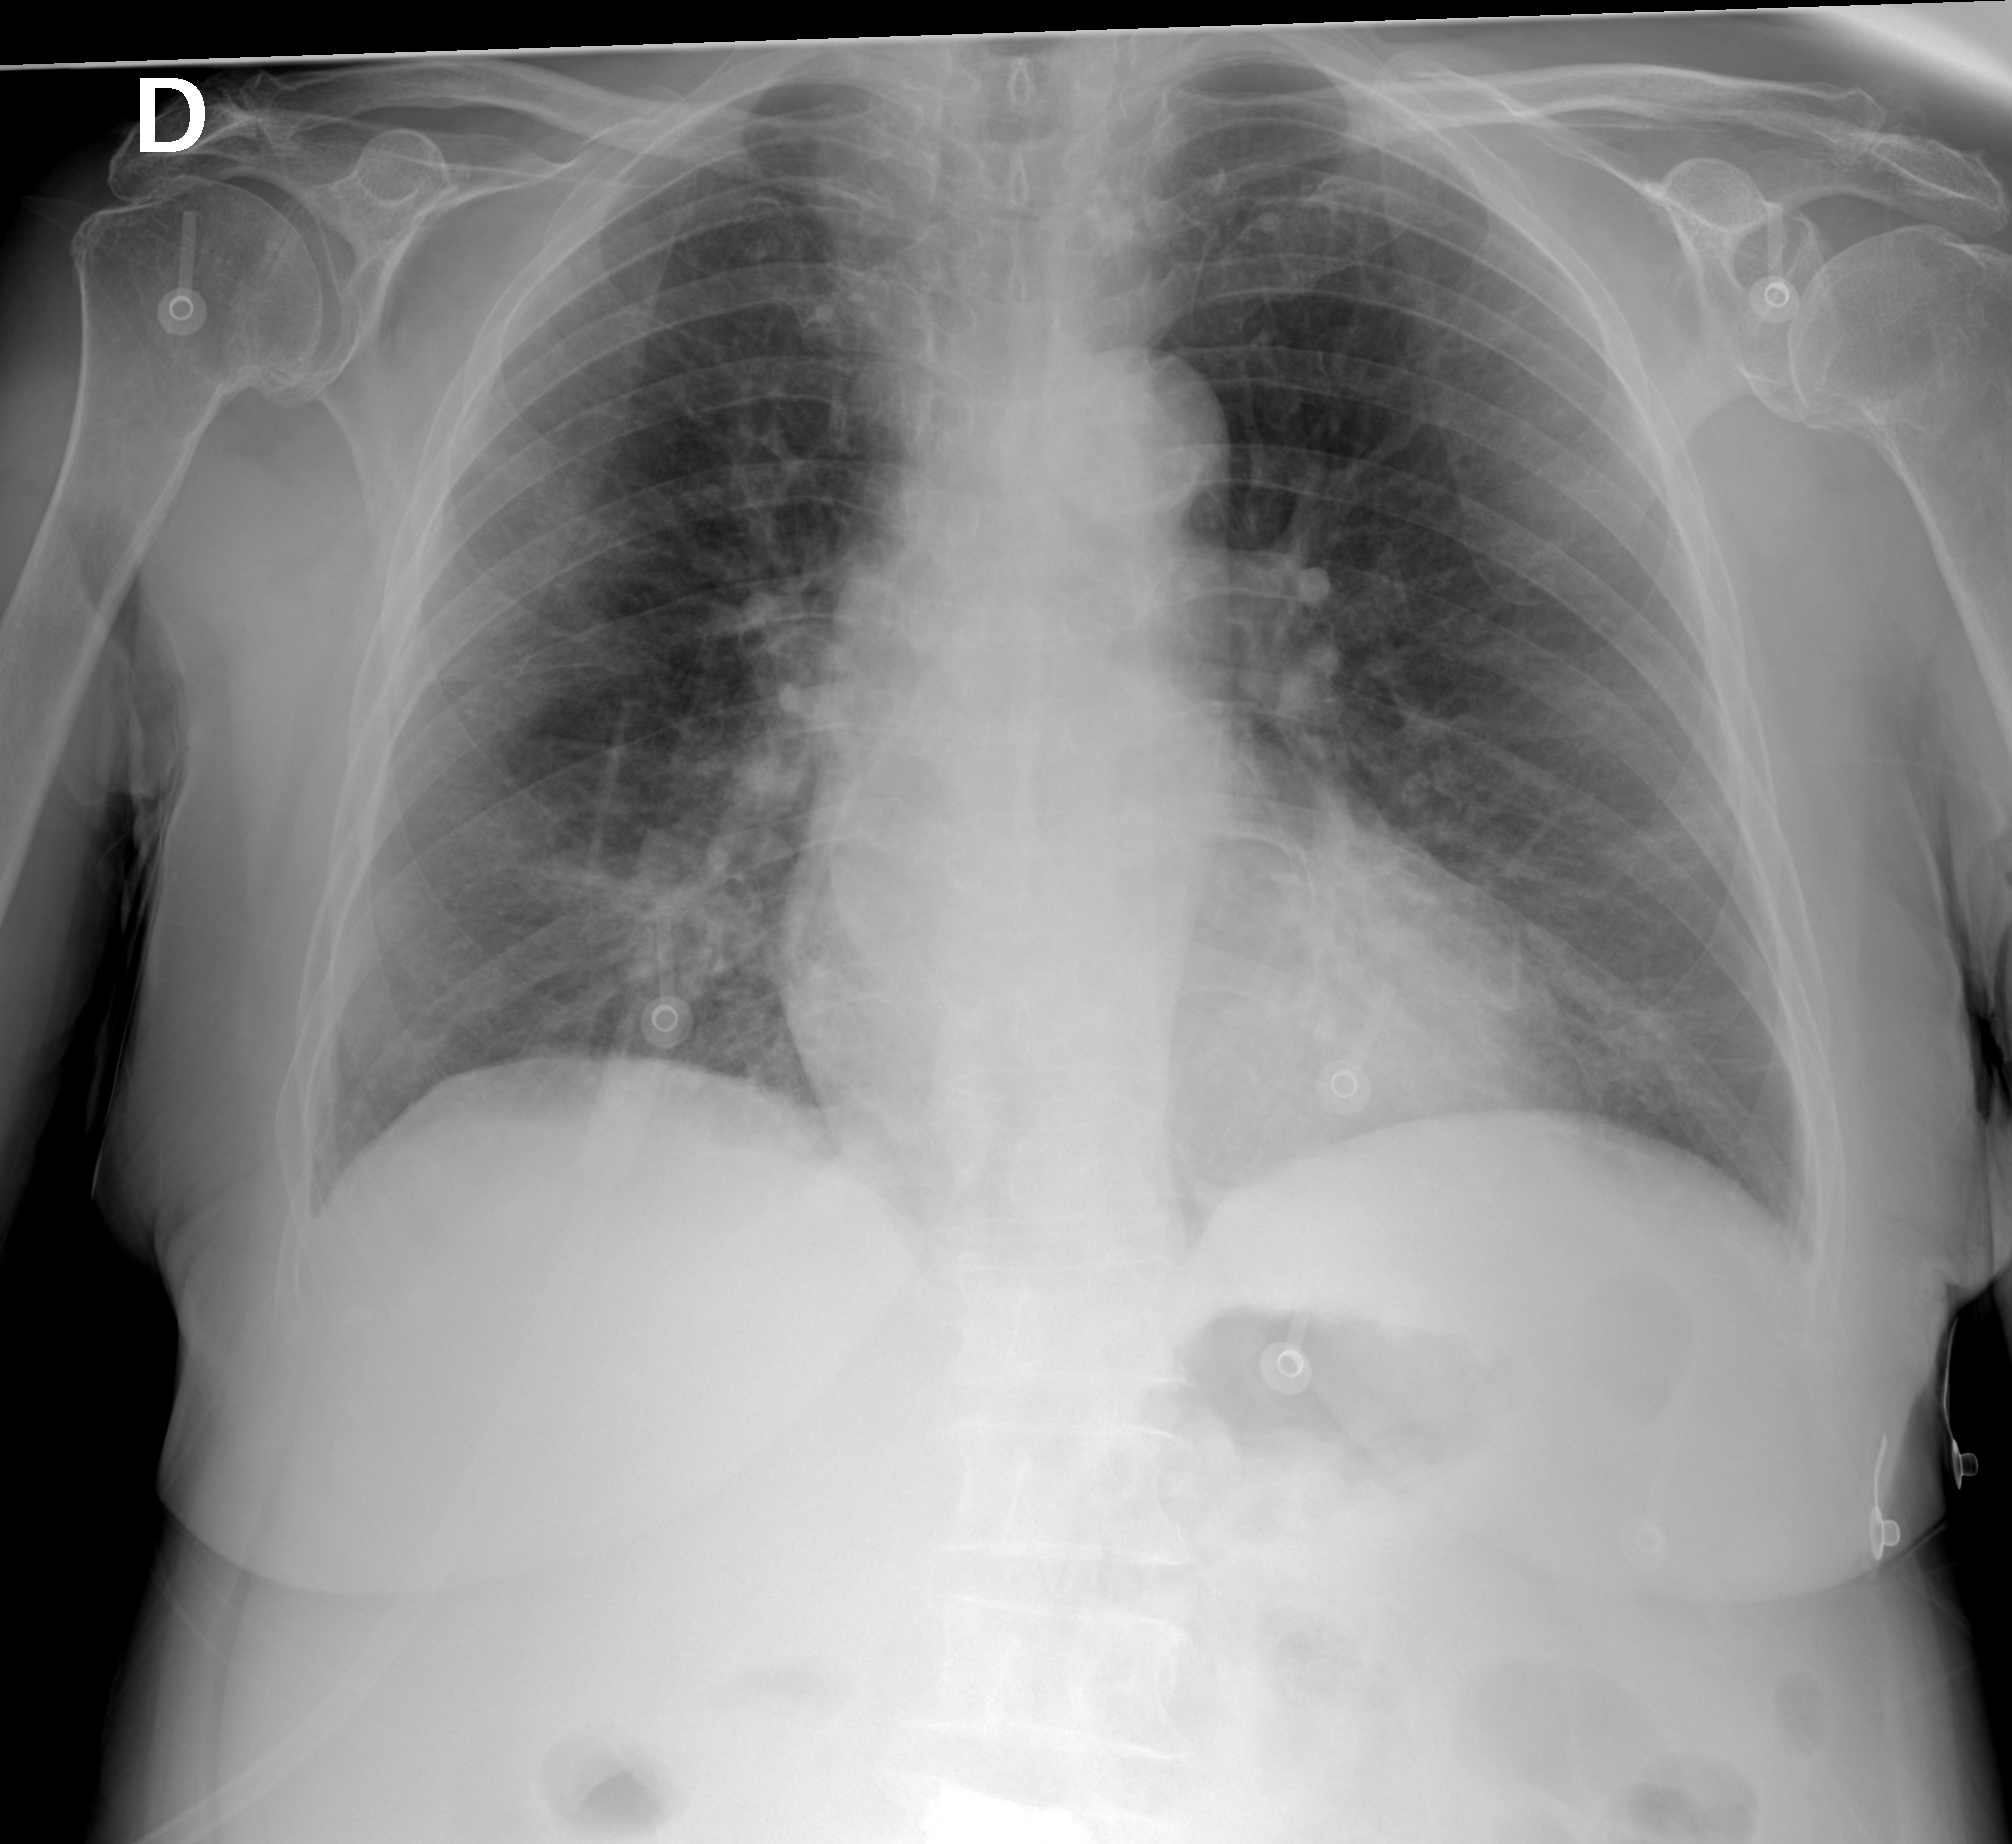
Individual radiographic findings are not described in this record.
Examination: chest radiograph, single AP (anteroposterior) view.
SARS-CoV-2 swab:
Positive.